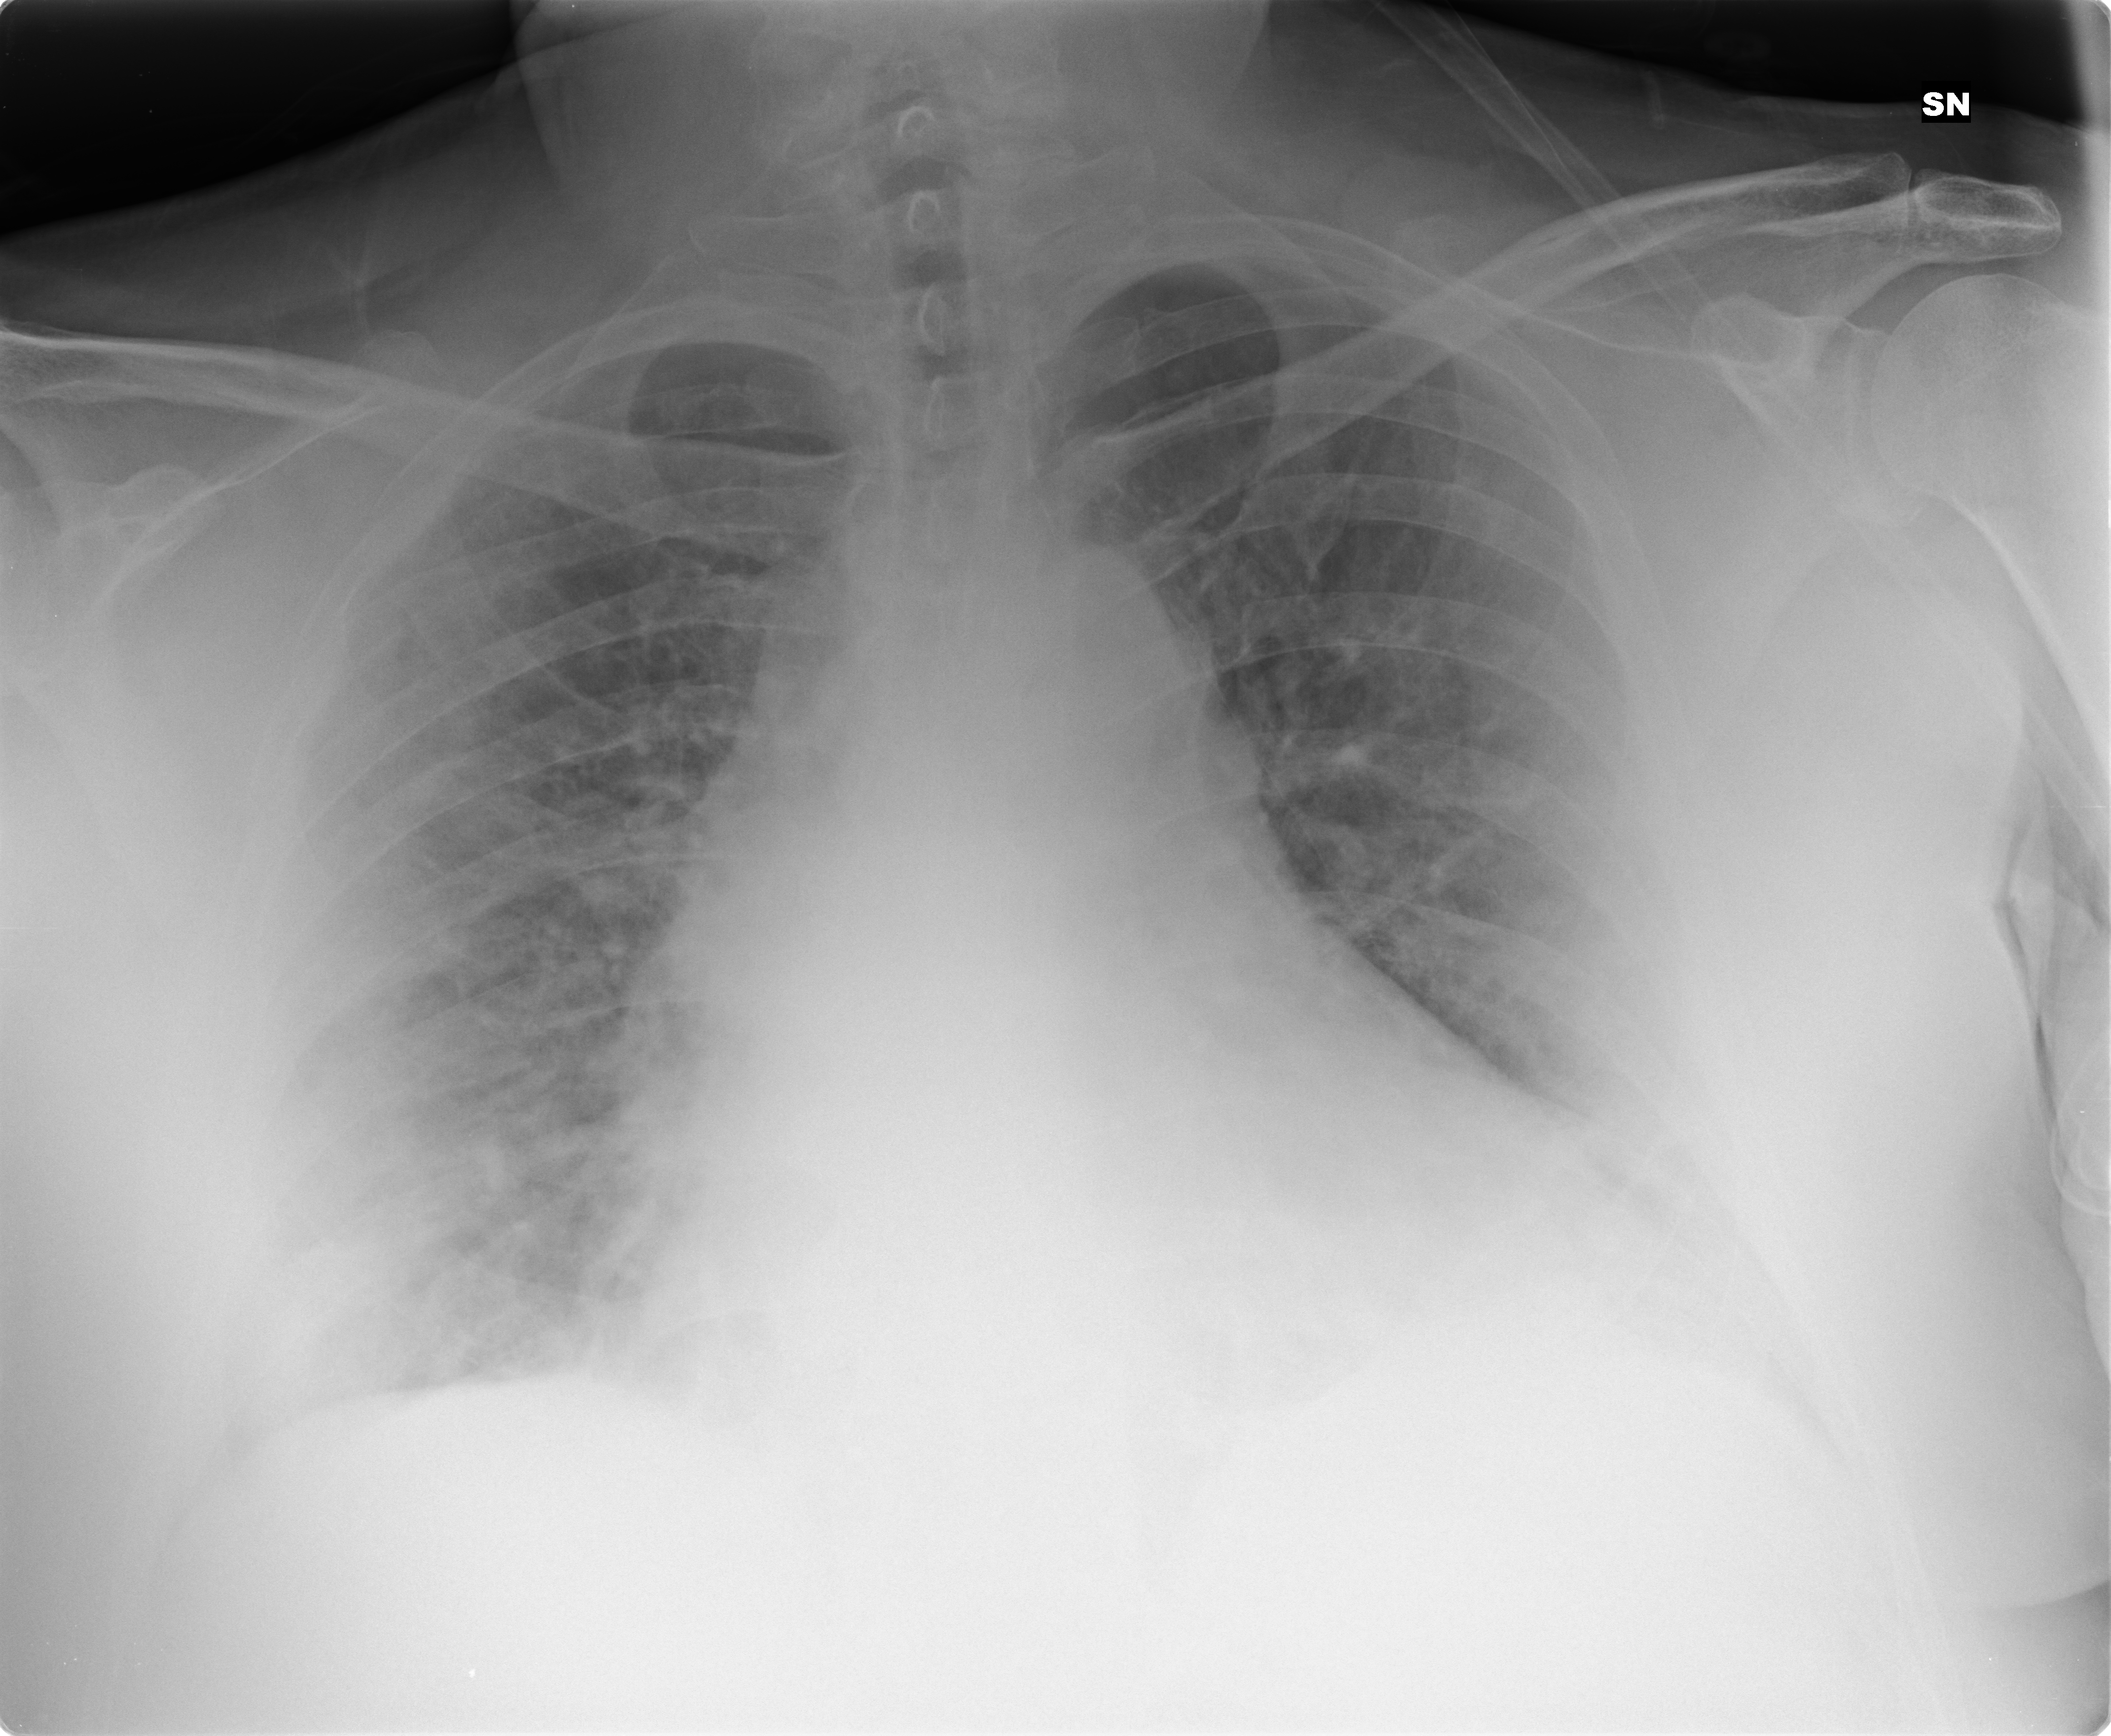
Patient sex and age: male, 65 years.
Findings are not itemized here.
Chest radiograph.
The patient's COVID-19 swab test came back positive.
The examination was labelled abnormal by radiologists.